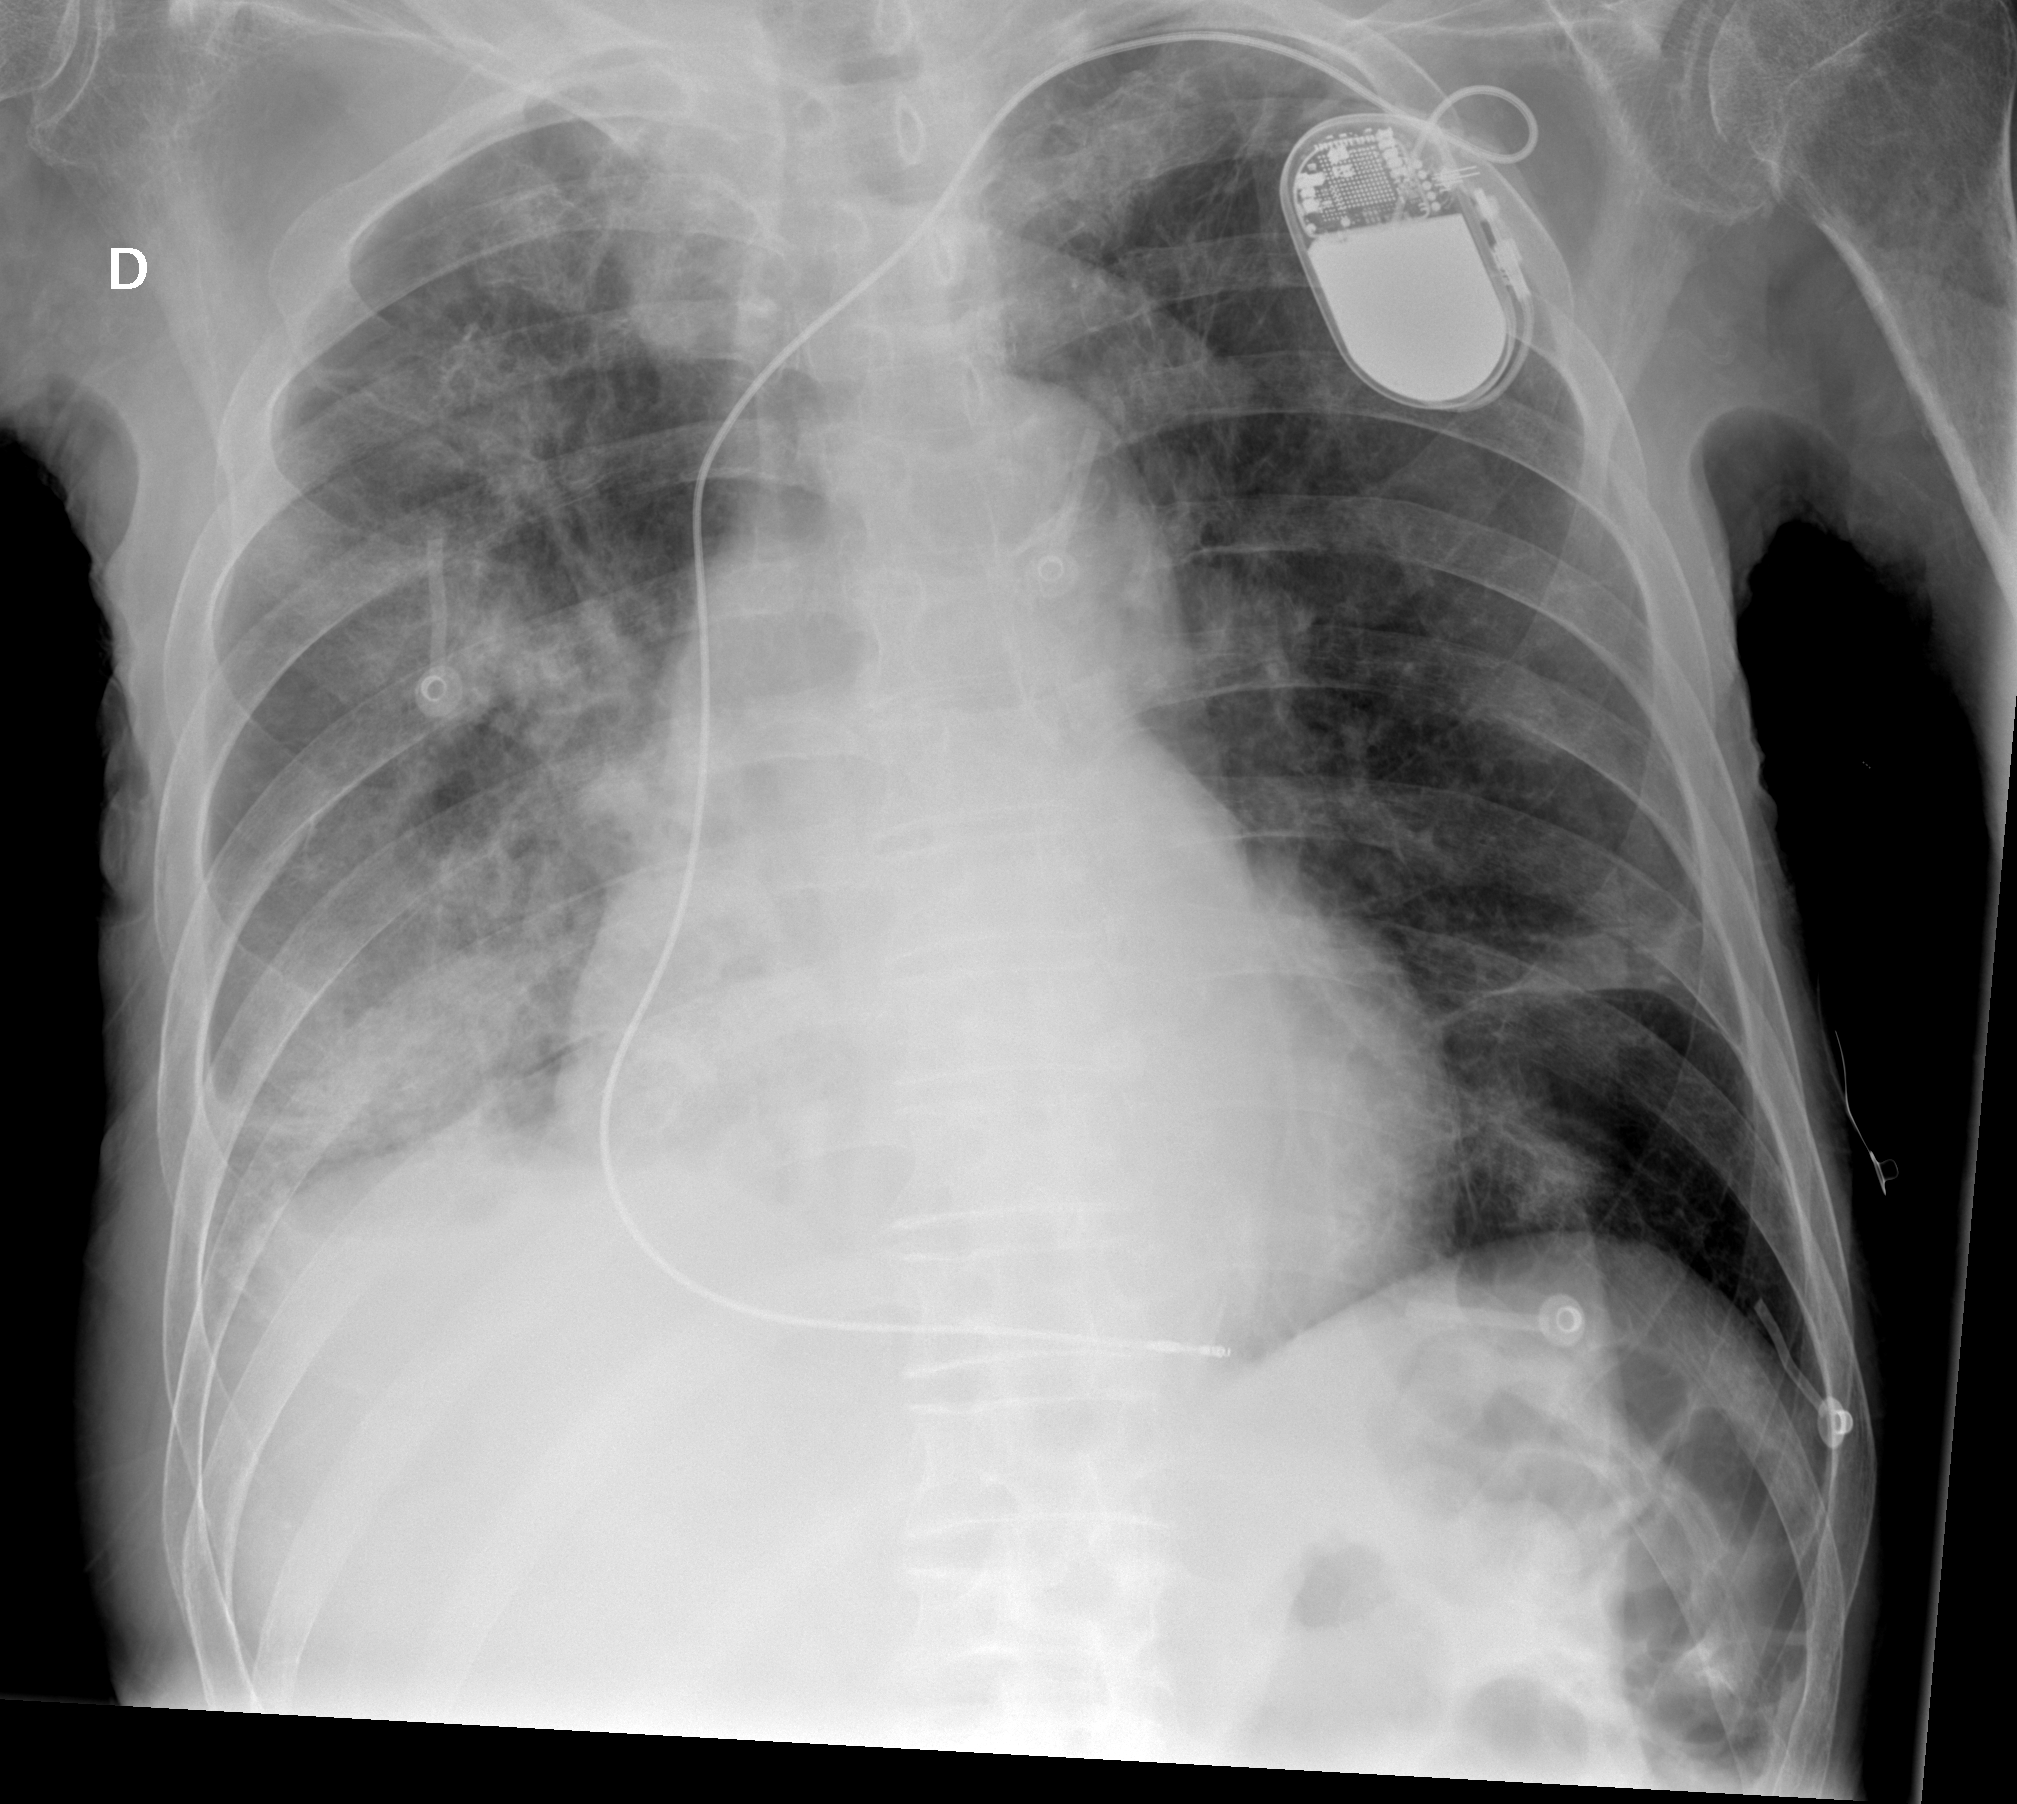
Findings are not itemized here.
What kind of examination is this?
Chest radiograph, AP view.
The patient's COVID-19 swab test came back negative.
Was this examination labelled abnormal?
Yes. The examination was classed as showing a radiological finding.